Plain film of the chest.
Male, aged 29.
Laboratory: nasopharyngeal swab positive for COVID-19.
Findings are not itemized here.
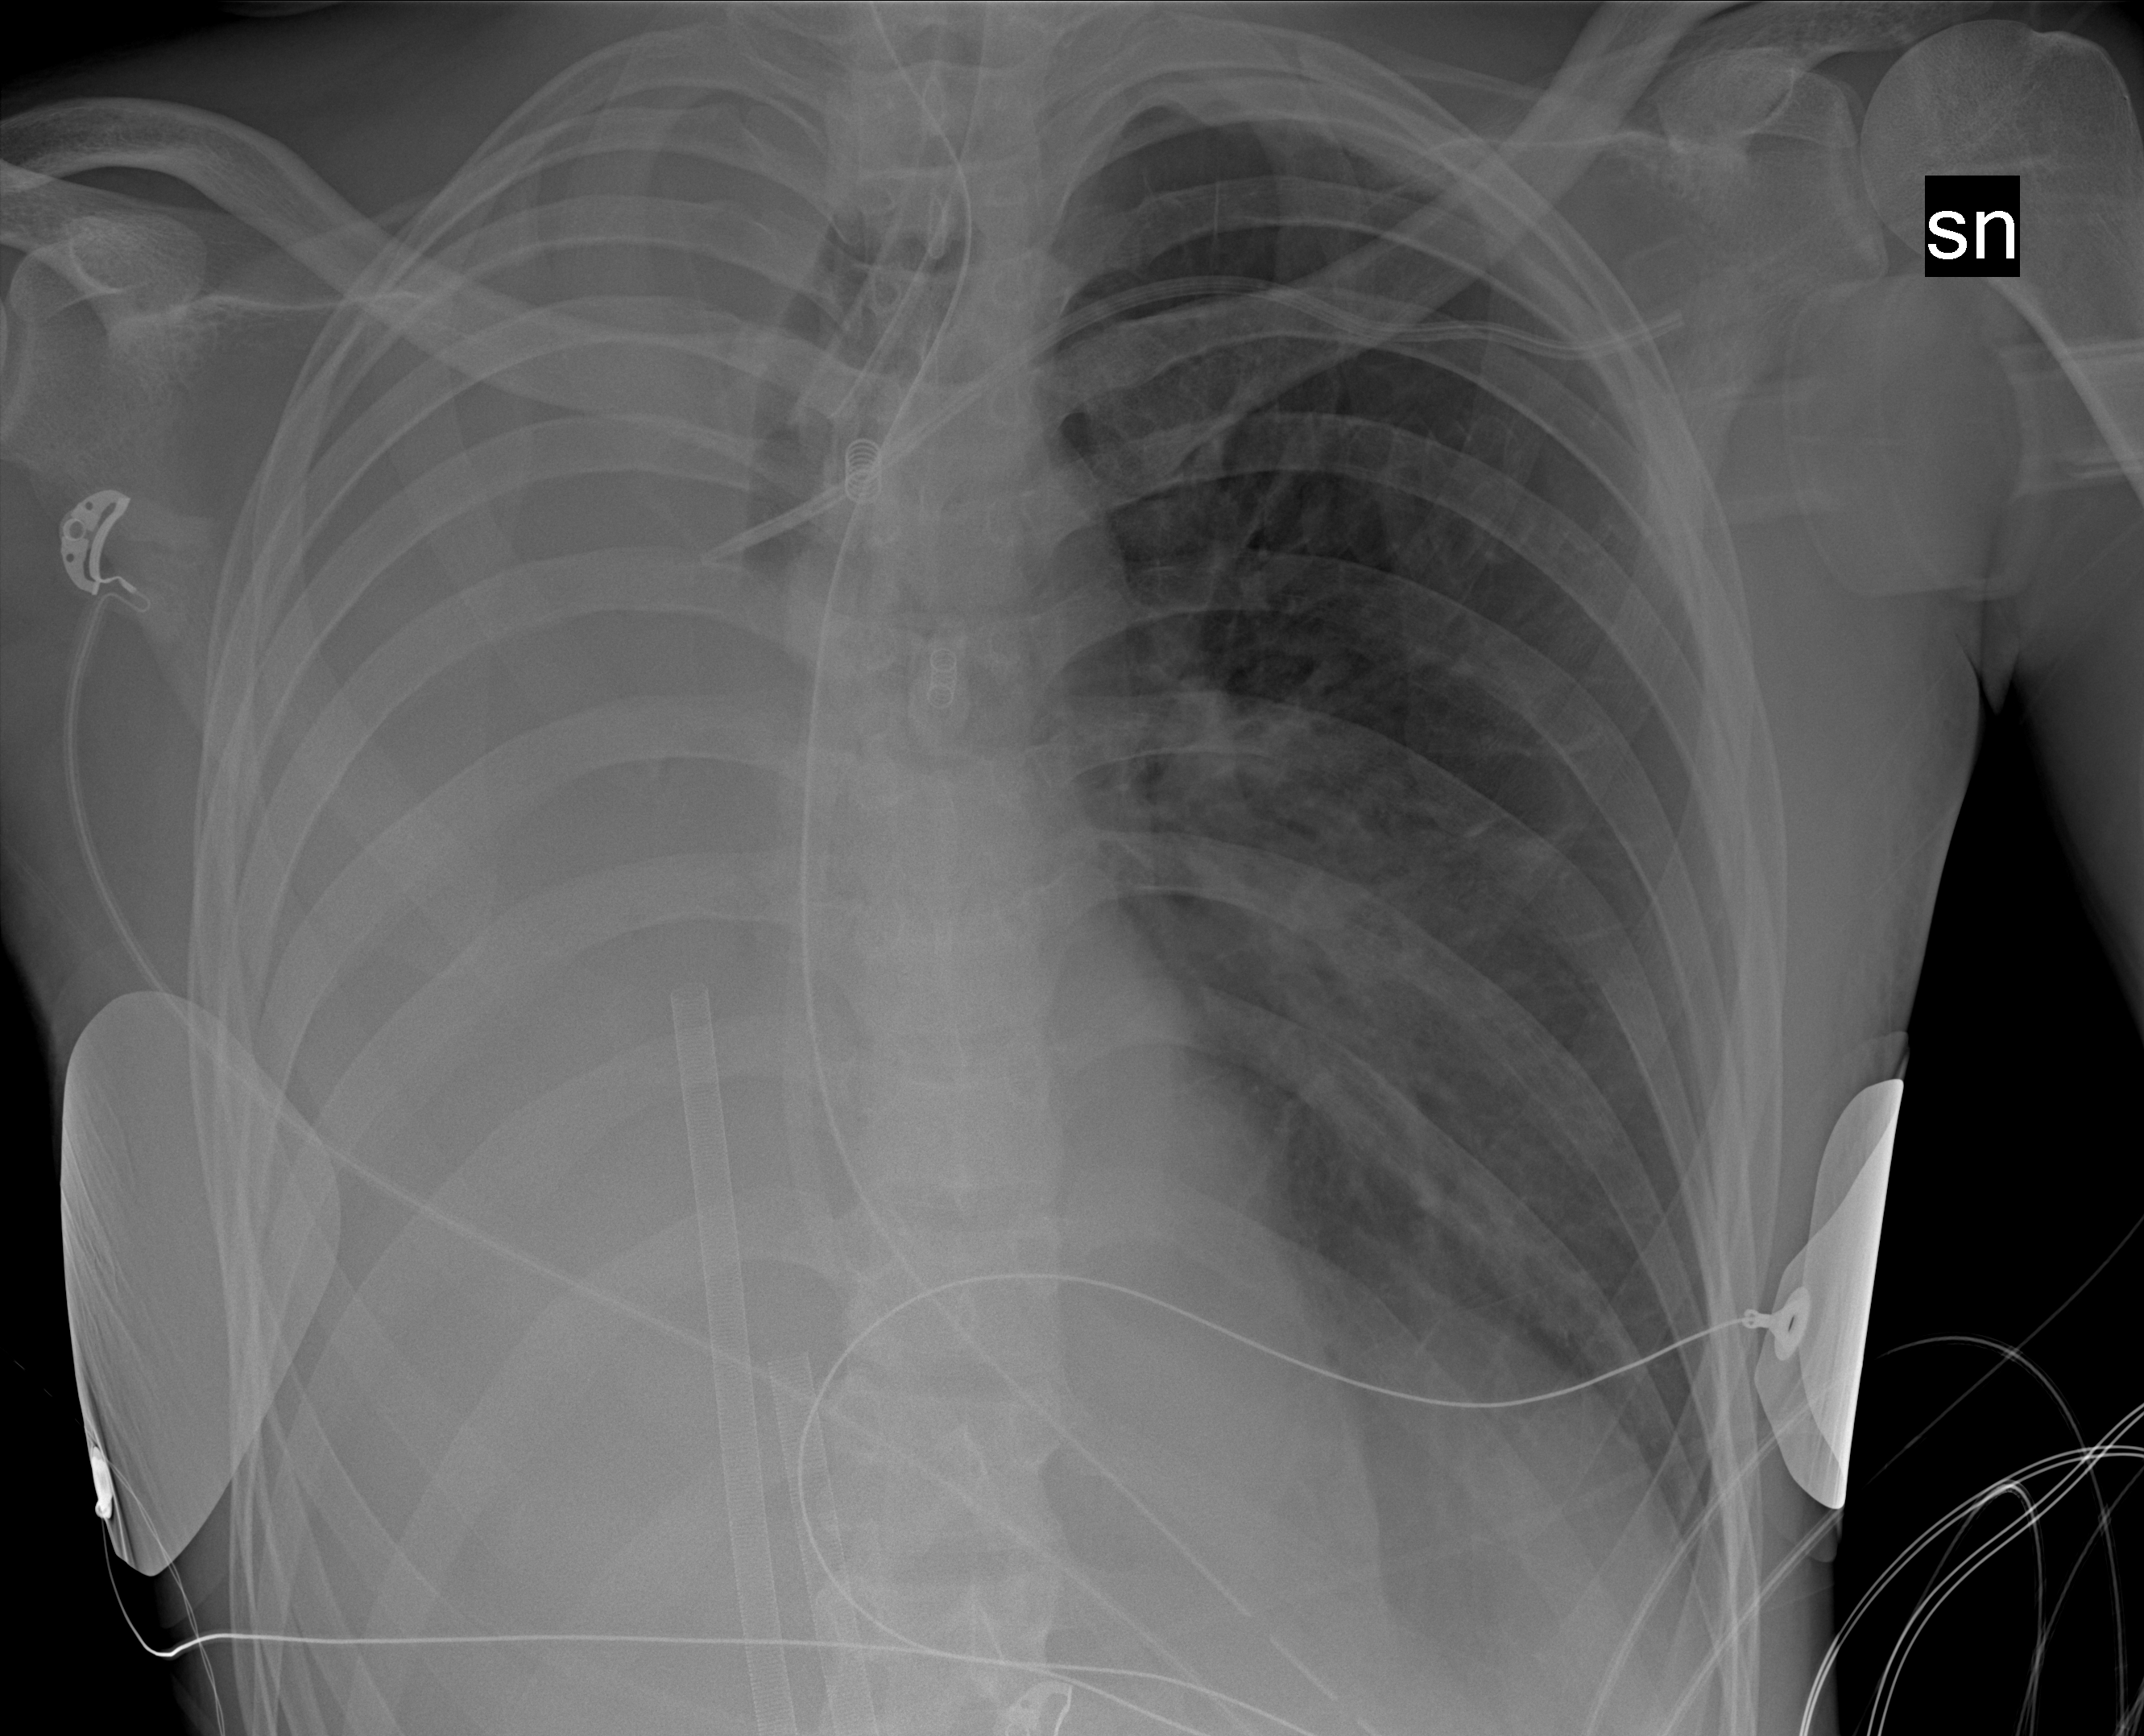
The examination was labelled abnormal by radiologists.